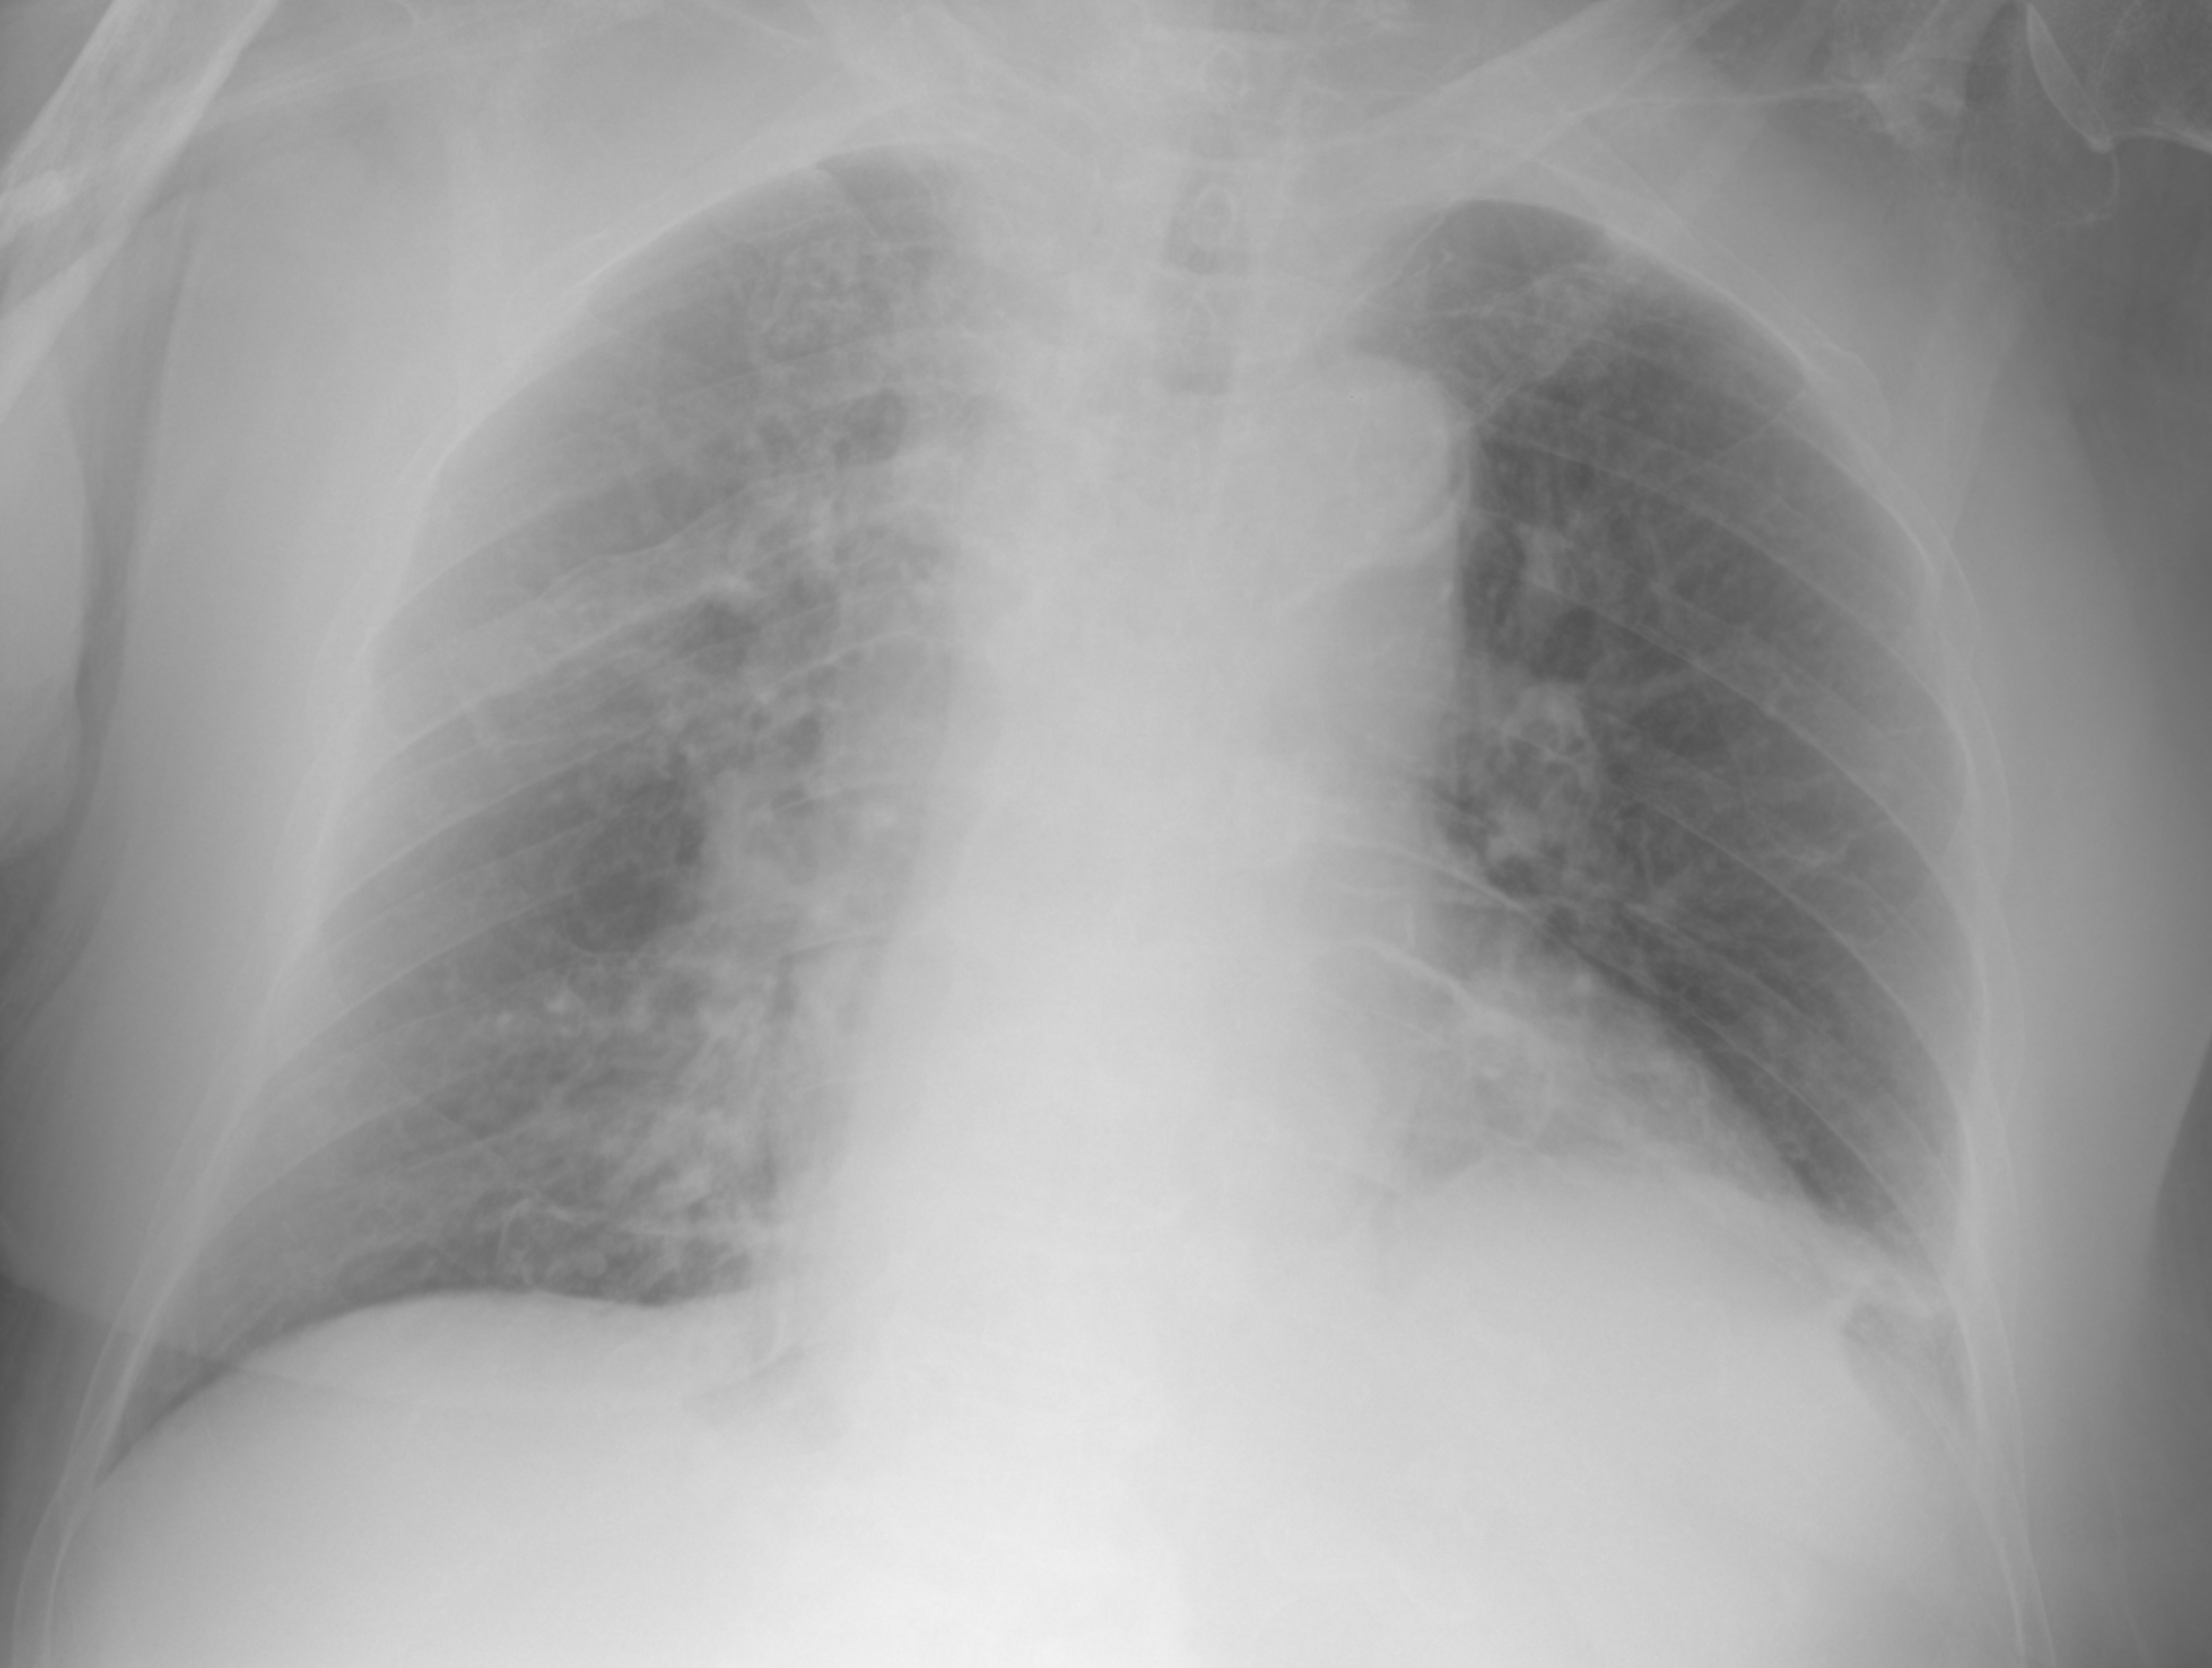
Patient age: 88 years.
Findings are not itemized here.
Study: chest X-ray
View: AP (anteroposterior)
Patient sex: female
SARS-CoV-2 swab result: positive (virus detected)